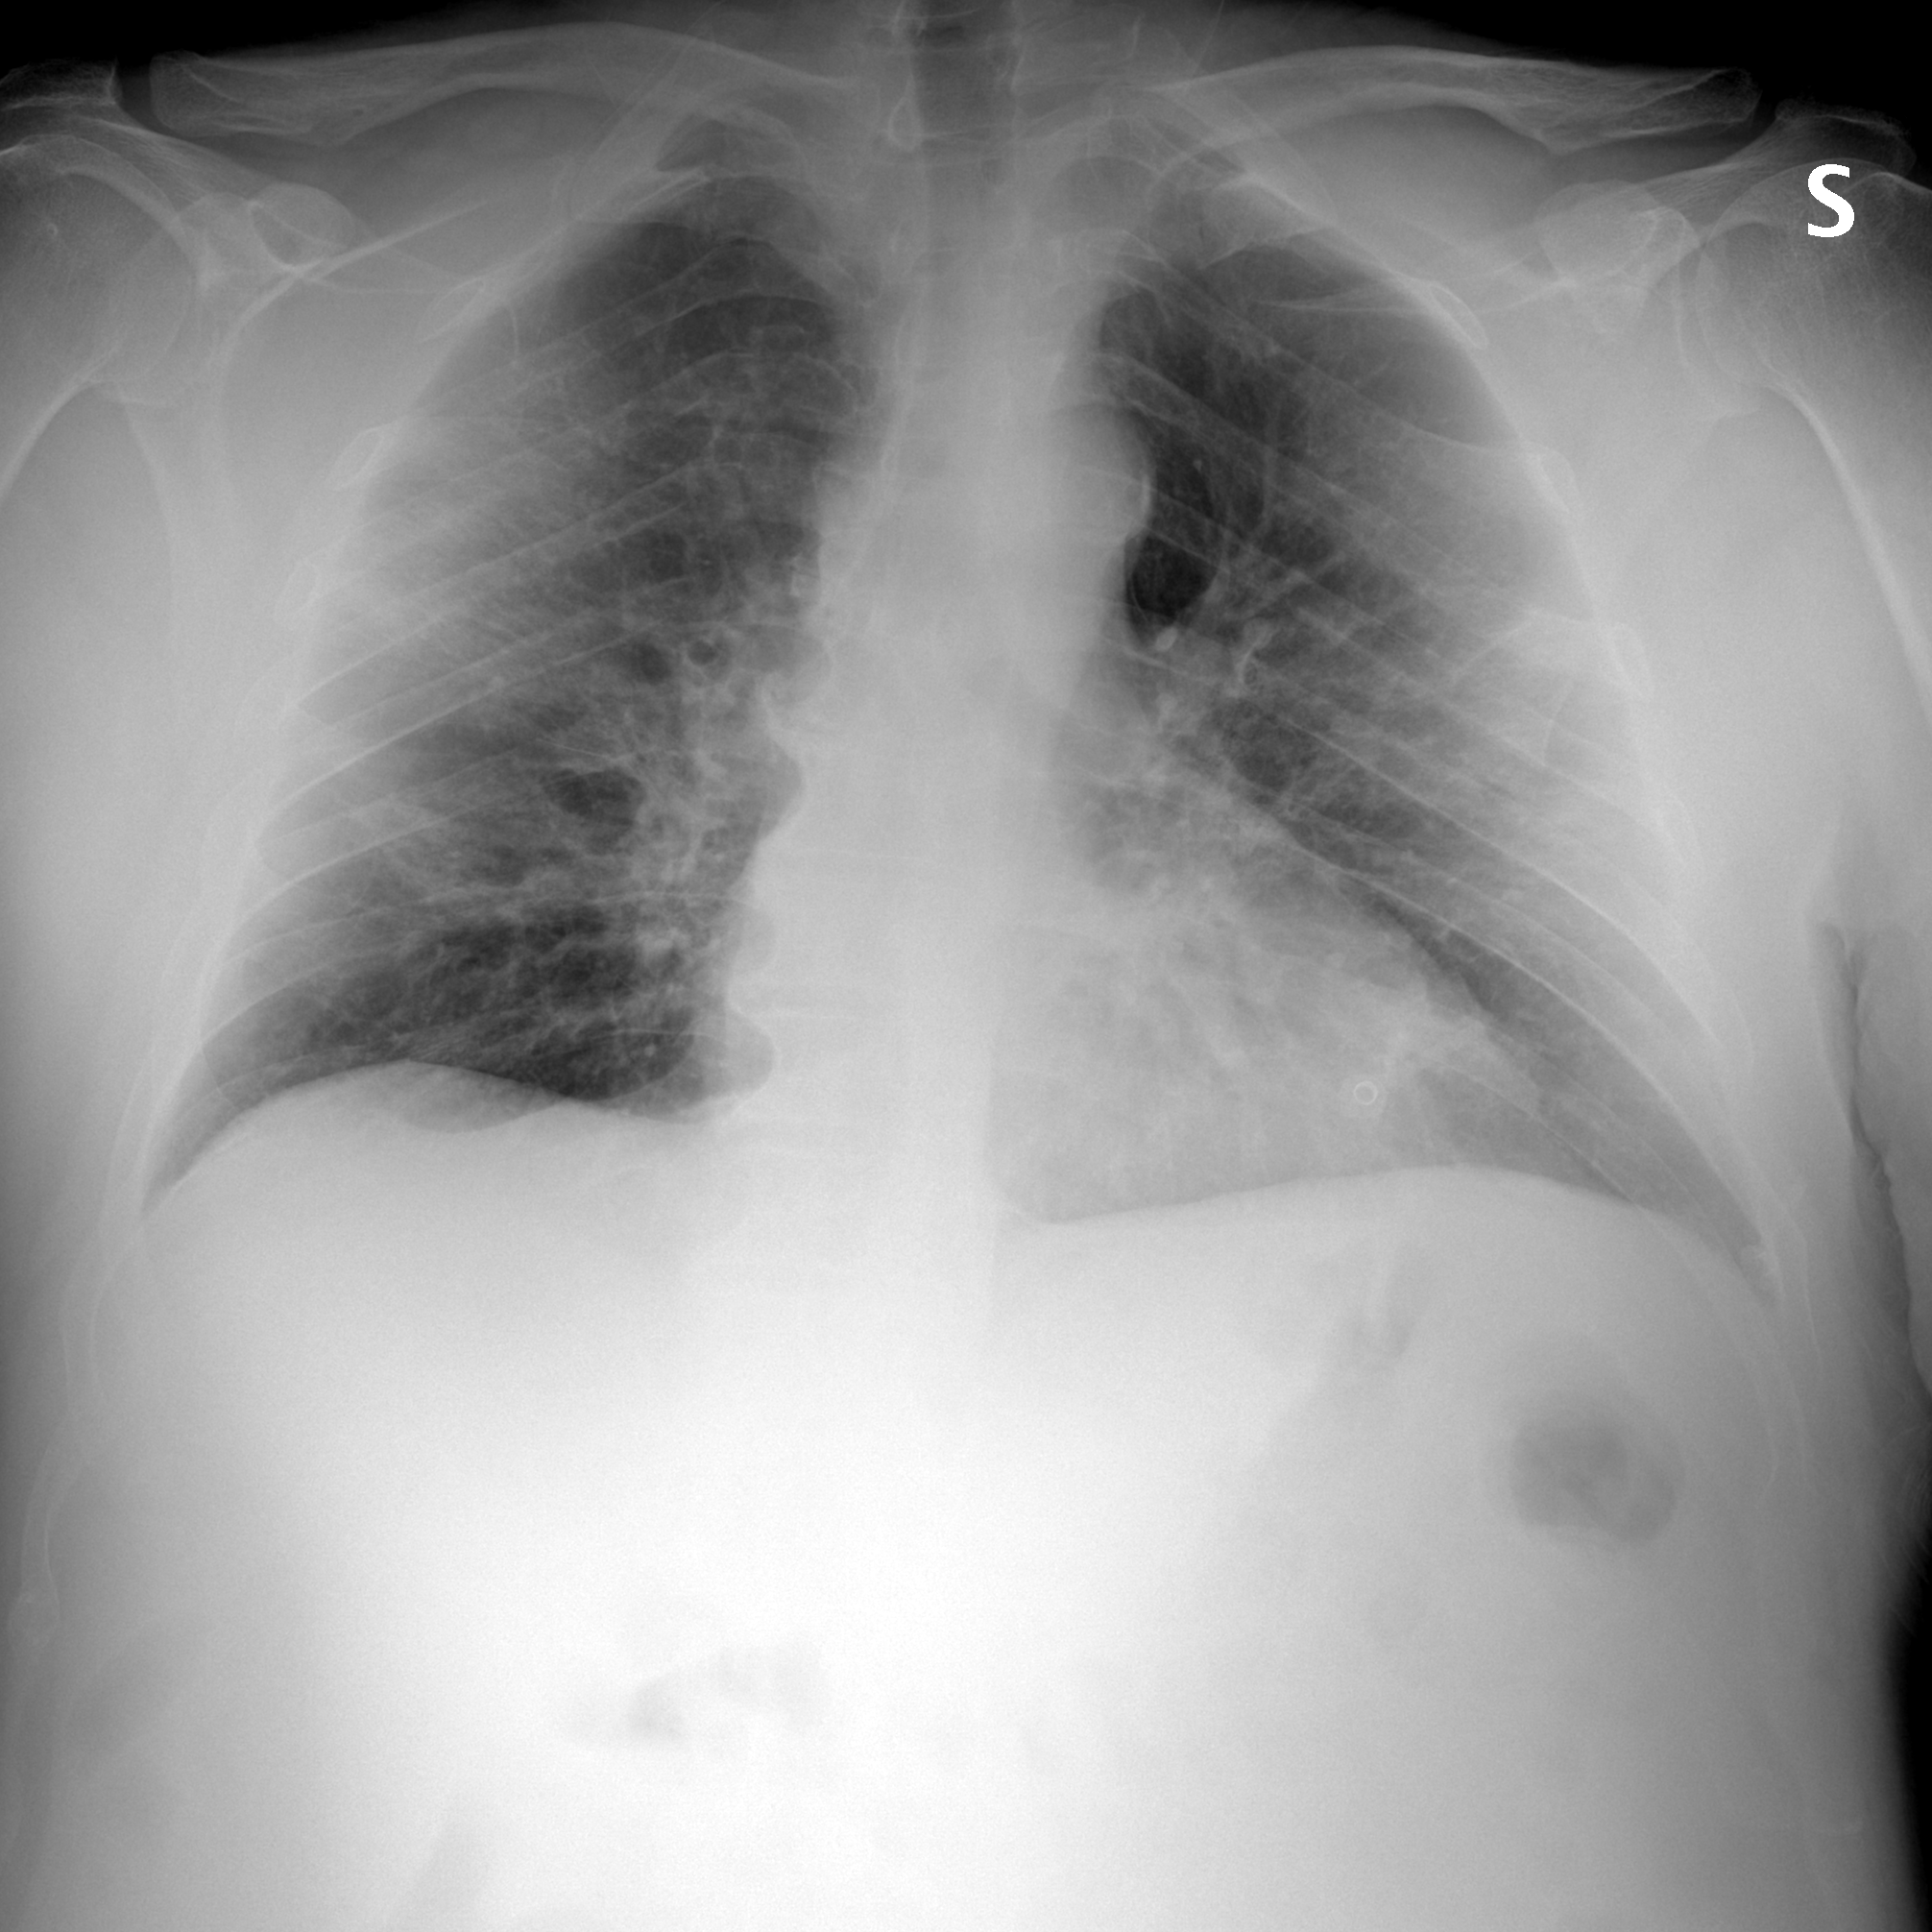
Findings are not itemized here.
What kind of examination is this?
CXR, anteroposterior (AP).
The nasopharyngeal swab was positive for SARS-CoV-2.